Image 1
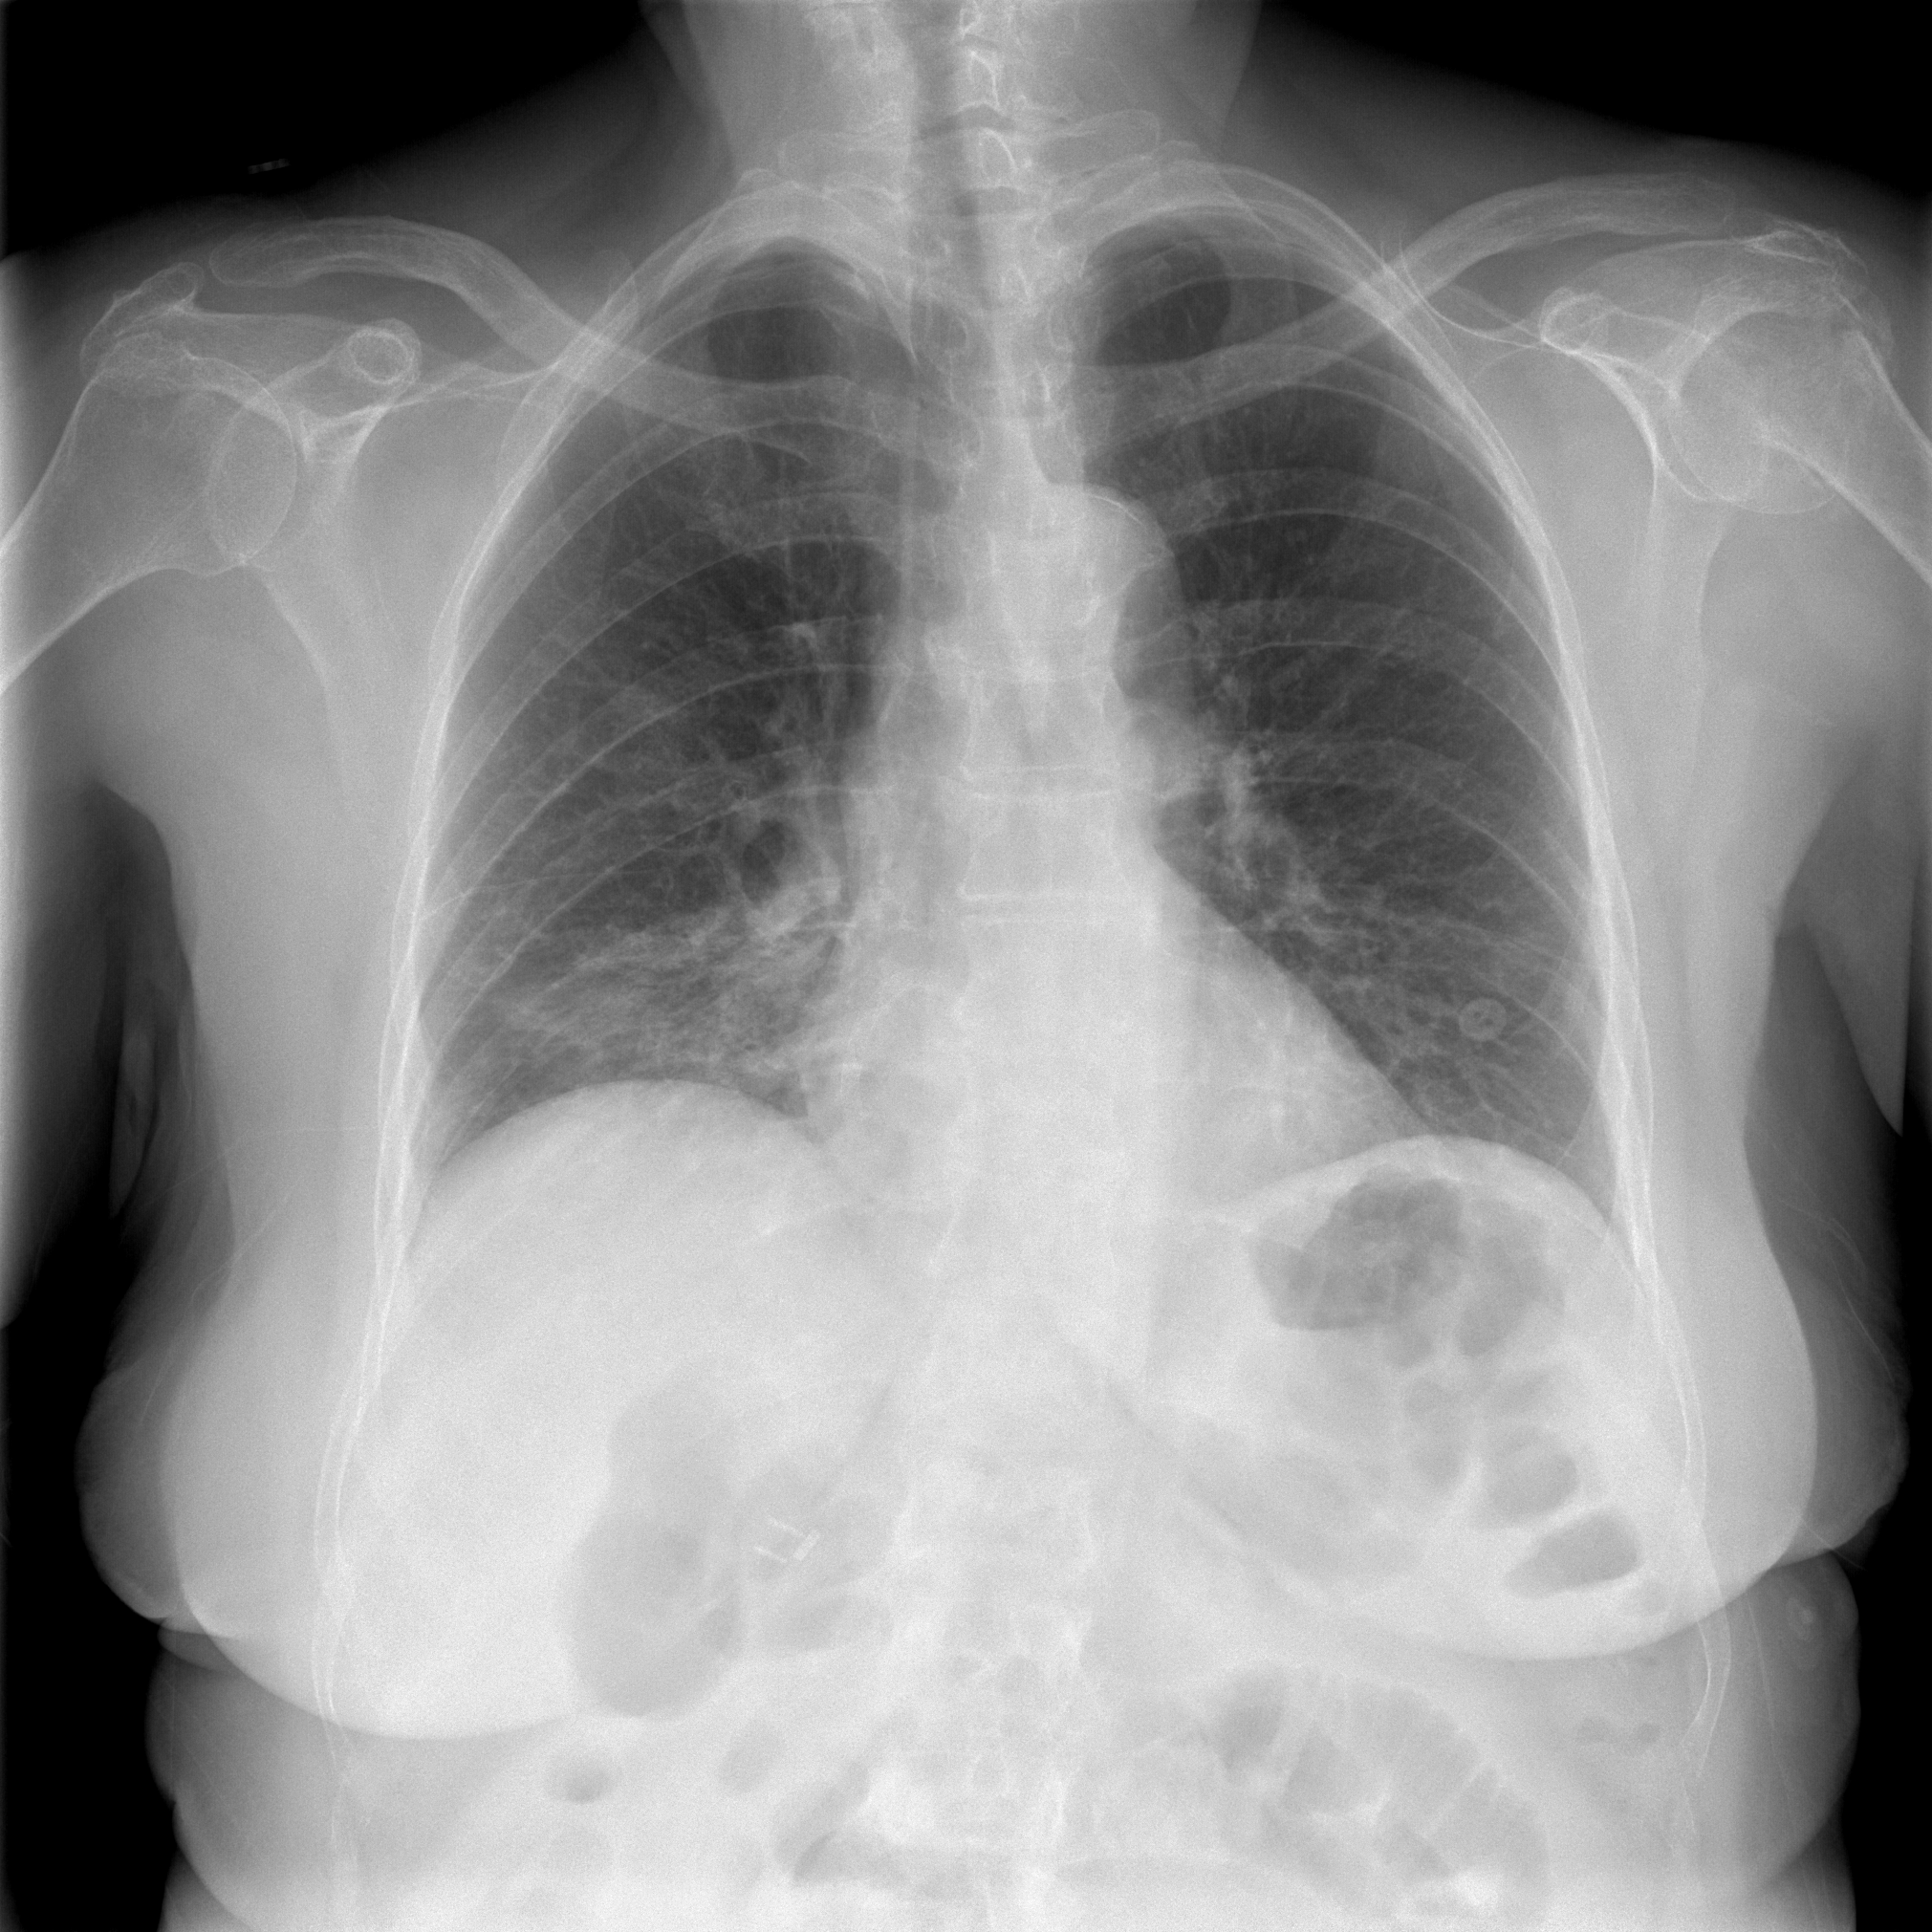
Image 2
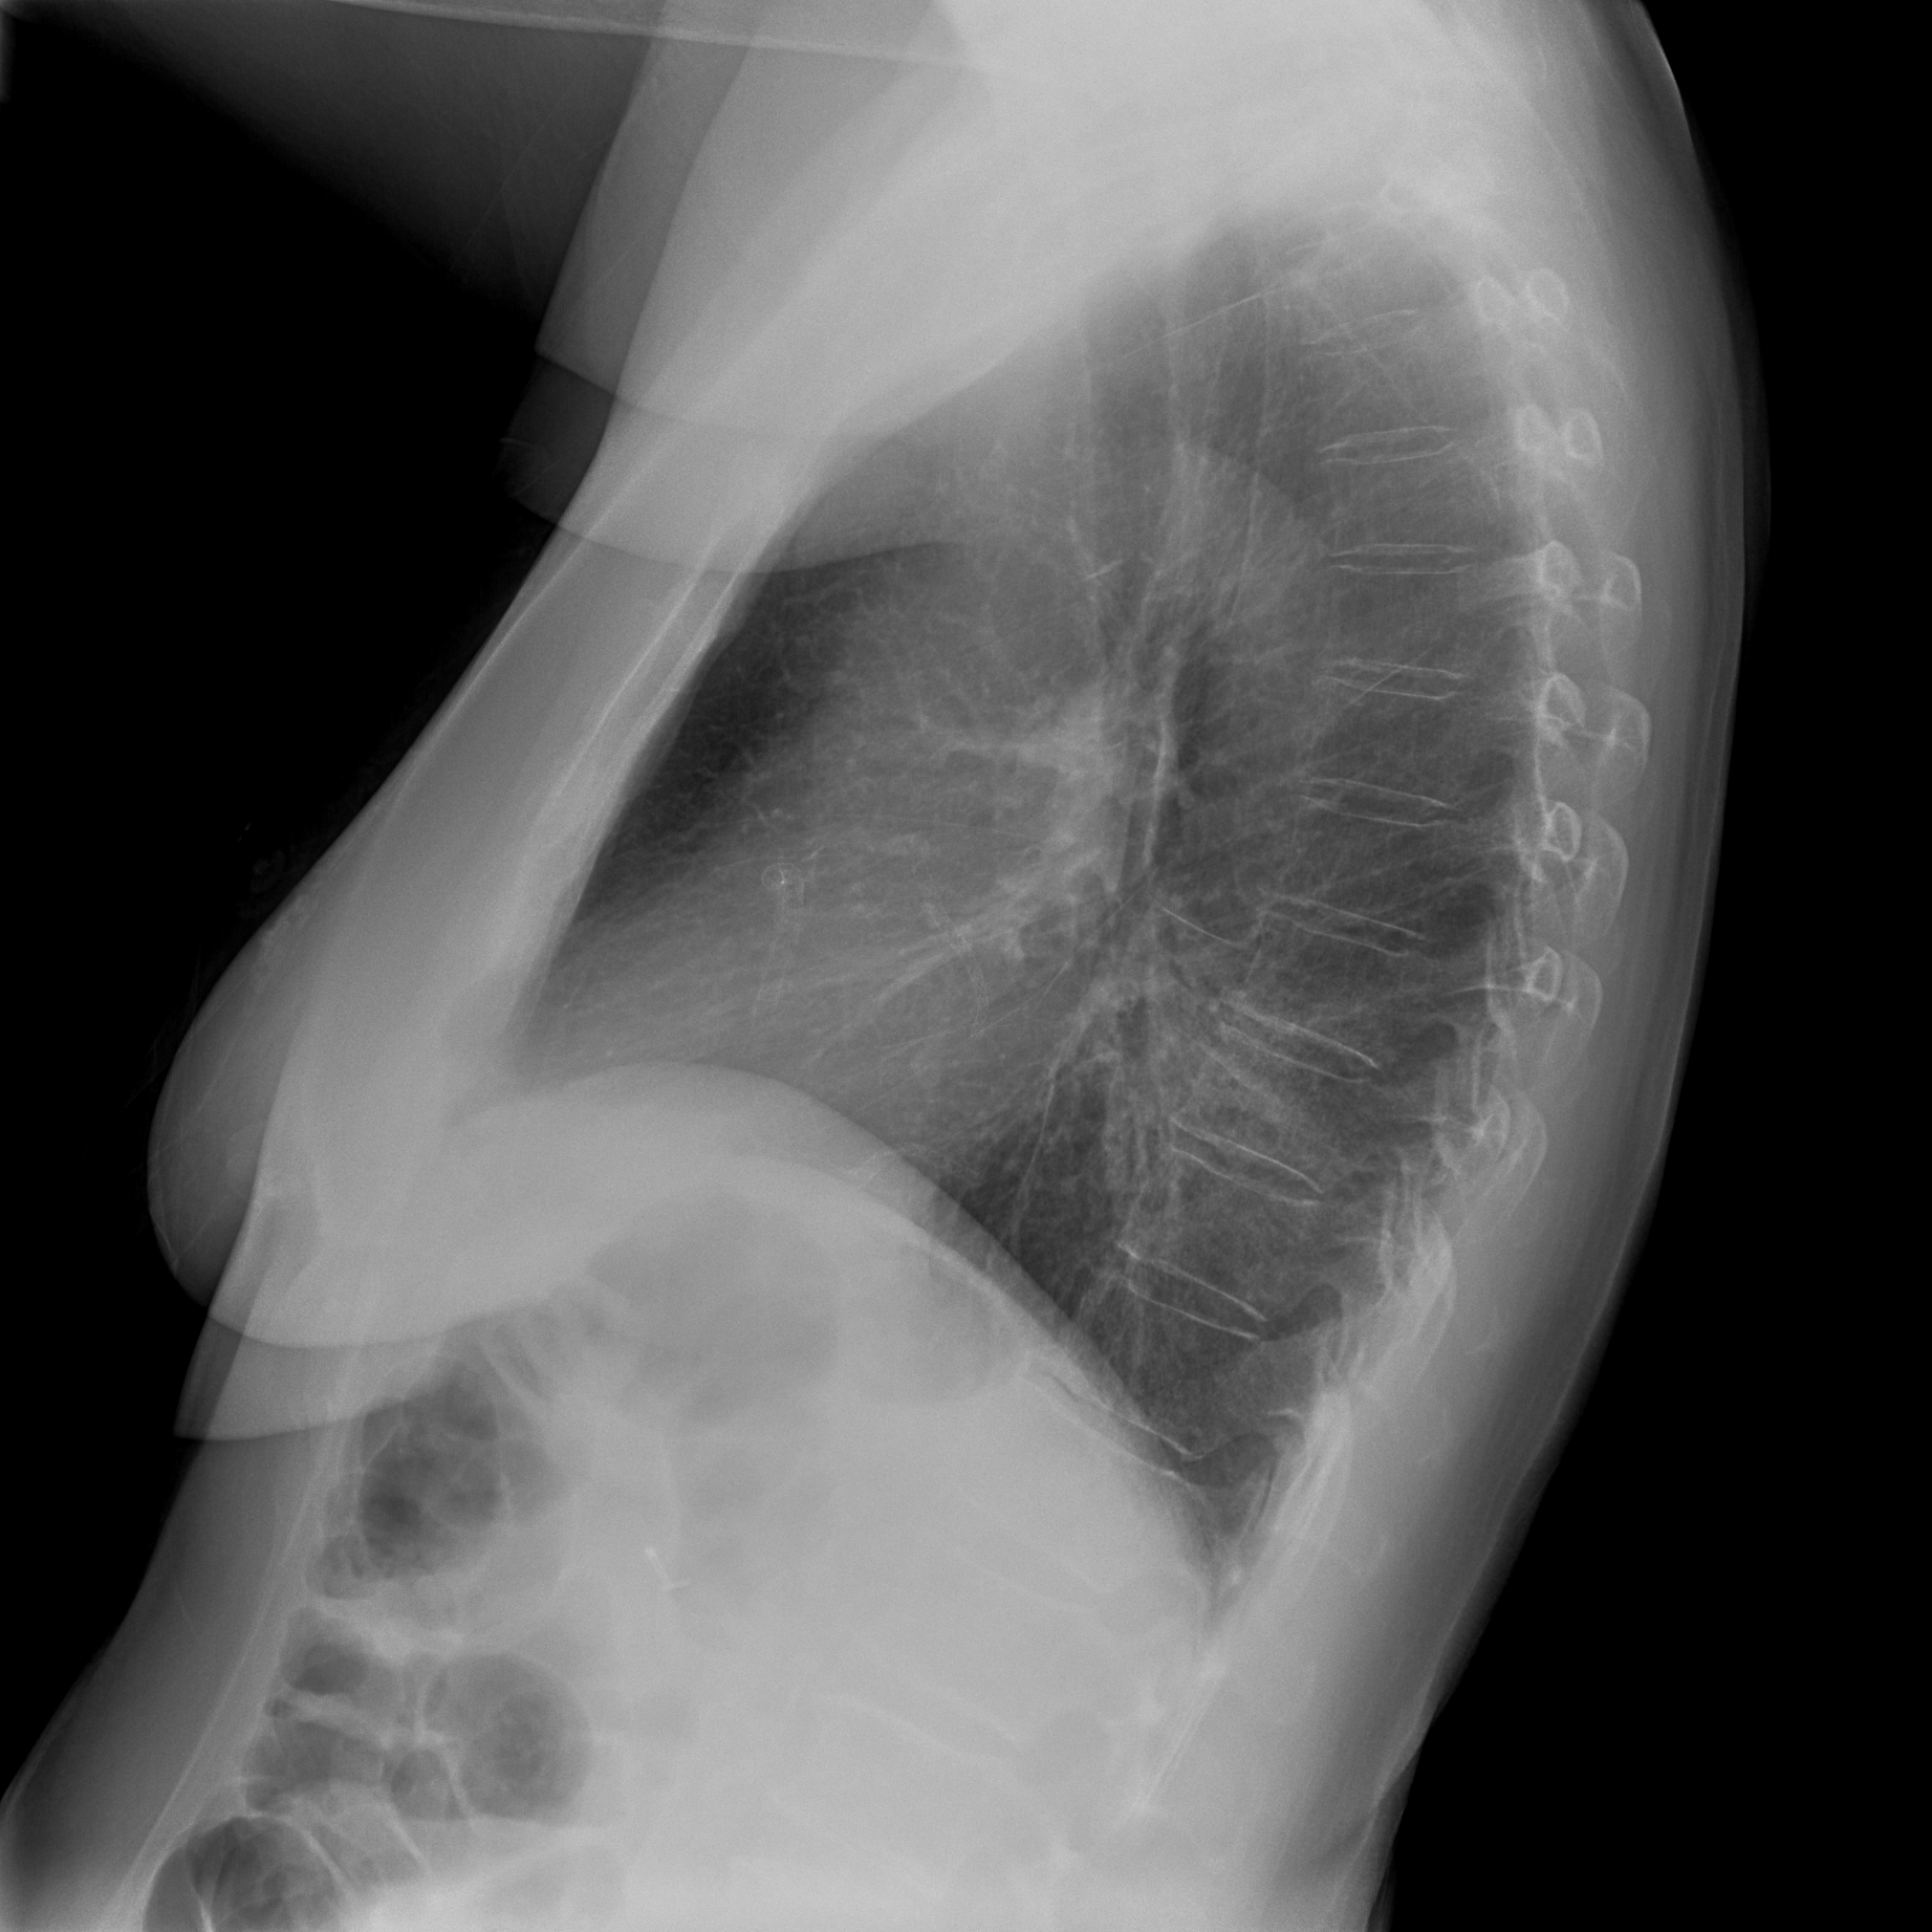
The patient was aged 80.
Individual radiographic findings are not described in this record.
{
  "study": "chest radiograph",
  "view": "PA (Image 1), lateral (Image 2)",
  "patient_sex": "female",
  "sars_cov_2_swab": "positive (virus detected)",
  "finding_label": "radiological finding recorded"
}